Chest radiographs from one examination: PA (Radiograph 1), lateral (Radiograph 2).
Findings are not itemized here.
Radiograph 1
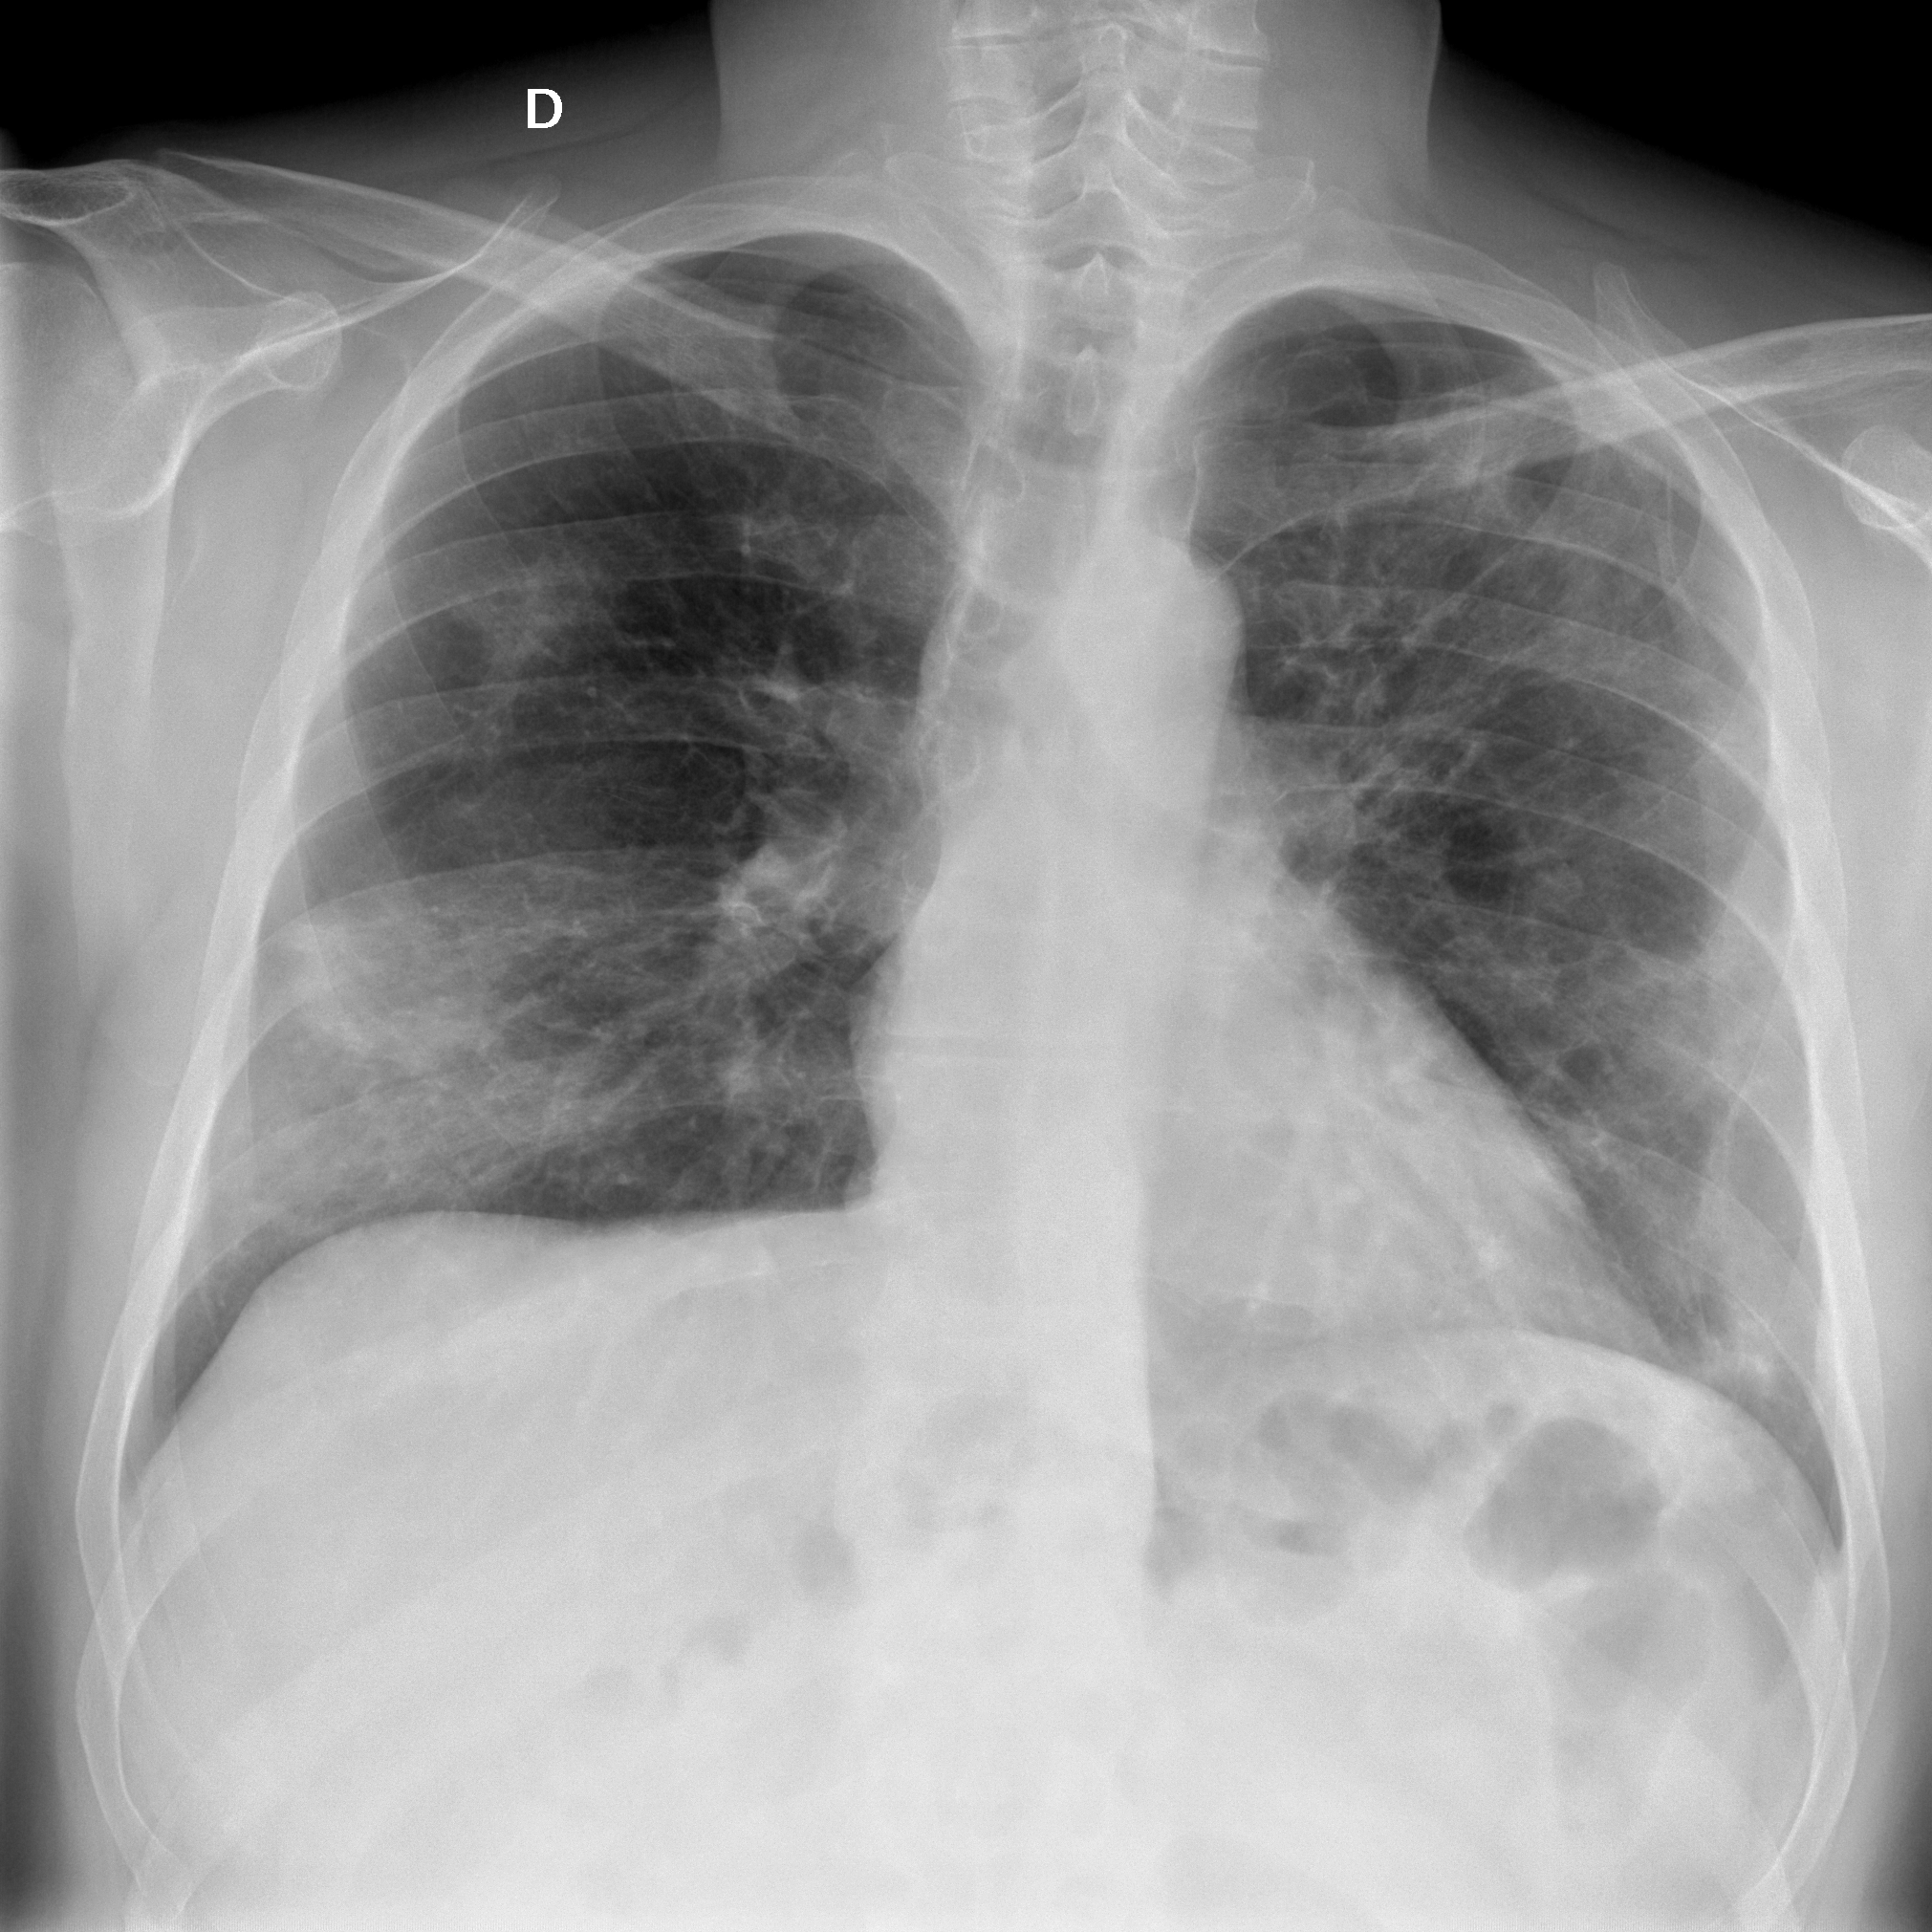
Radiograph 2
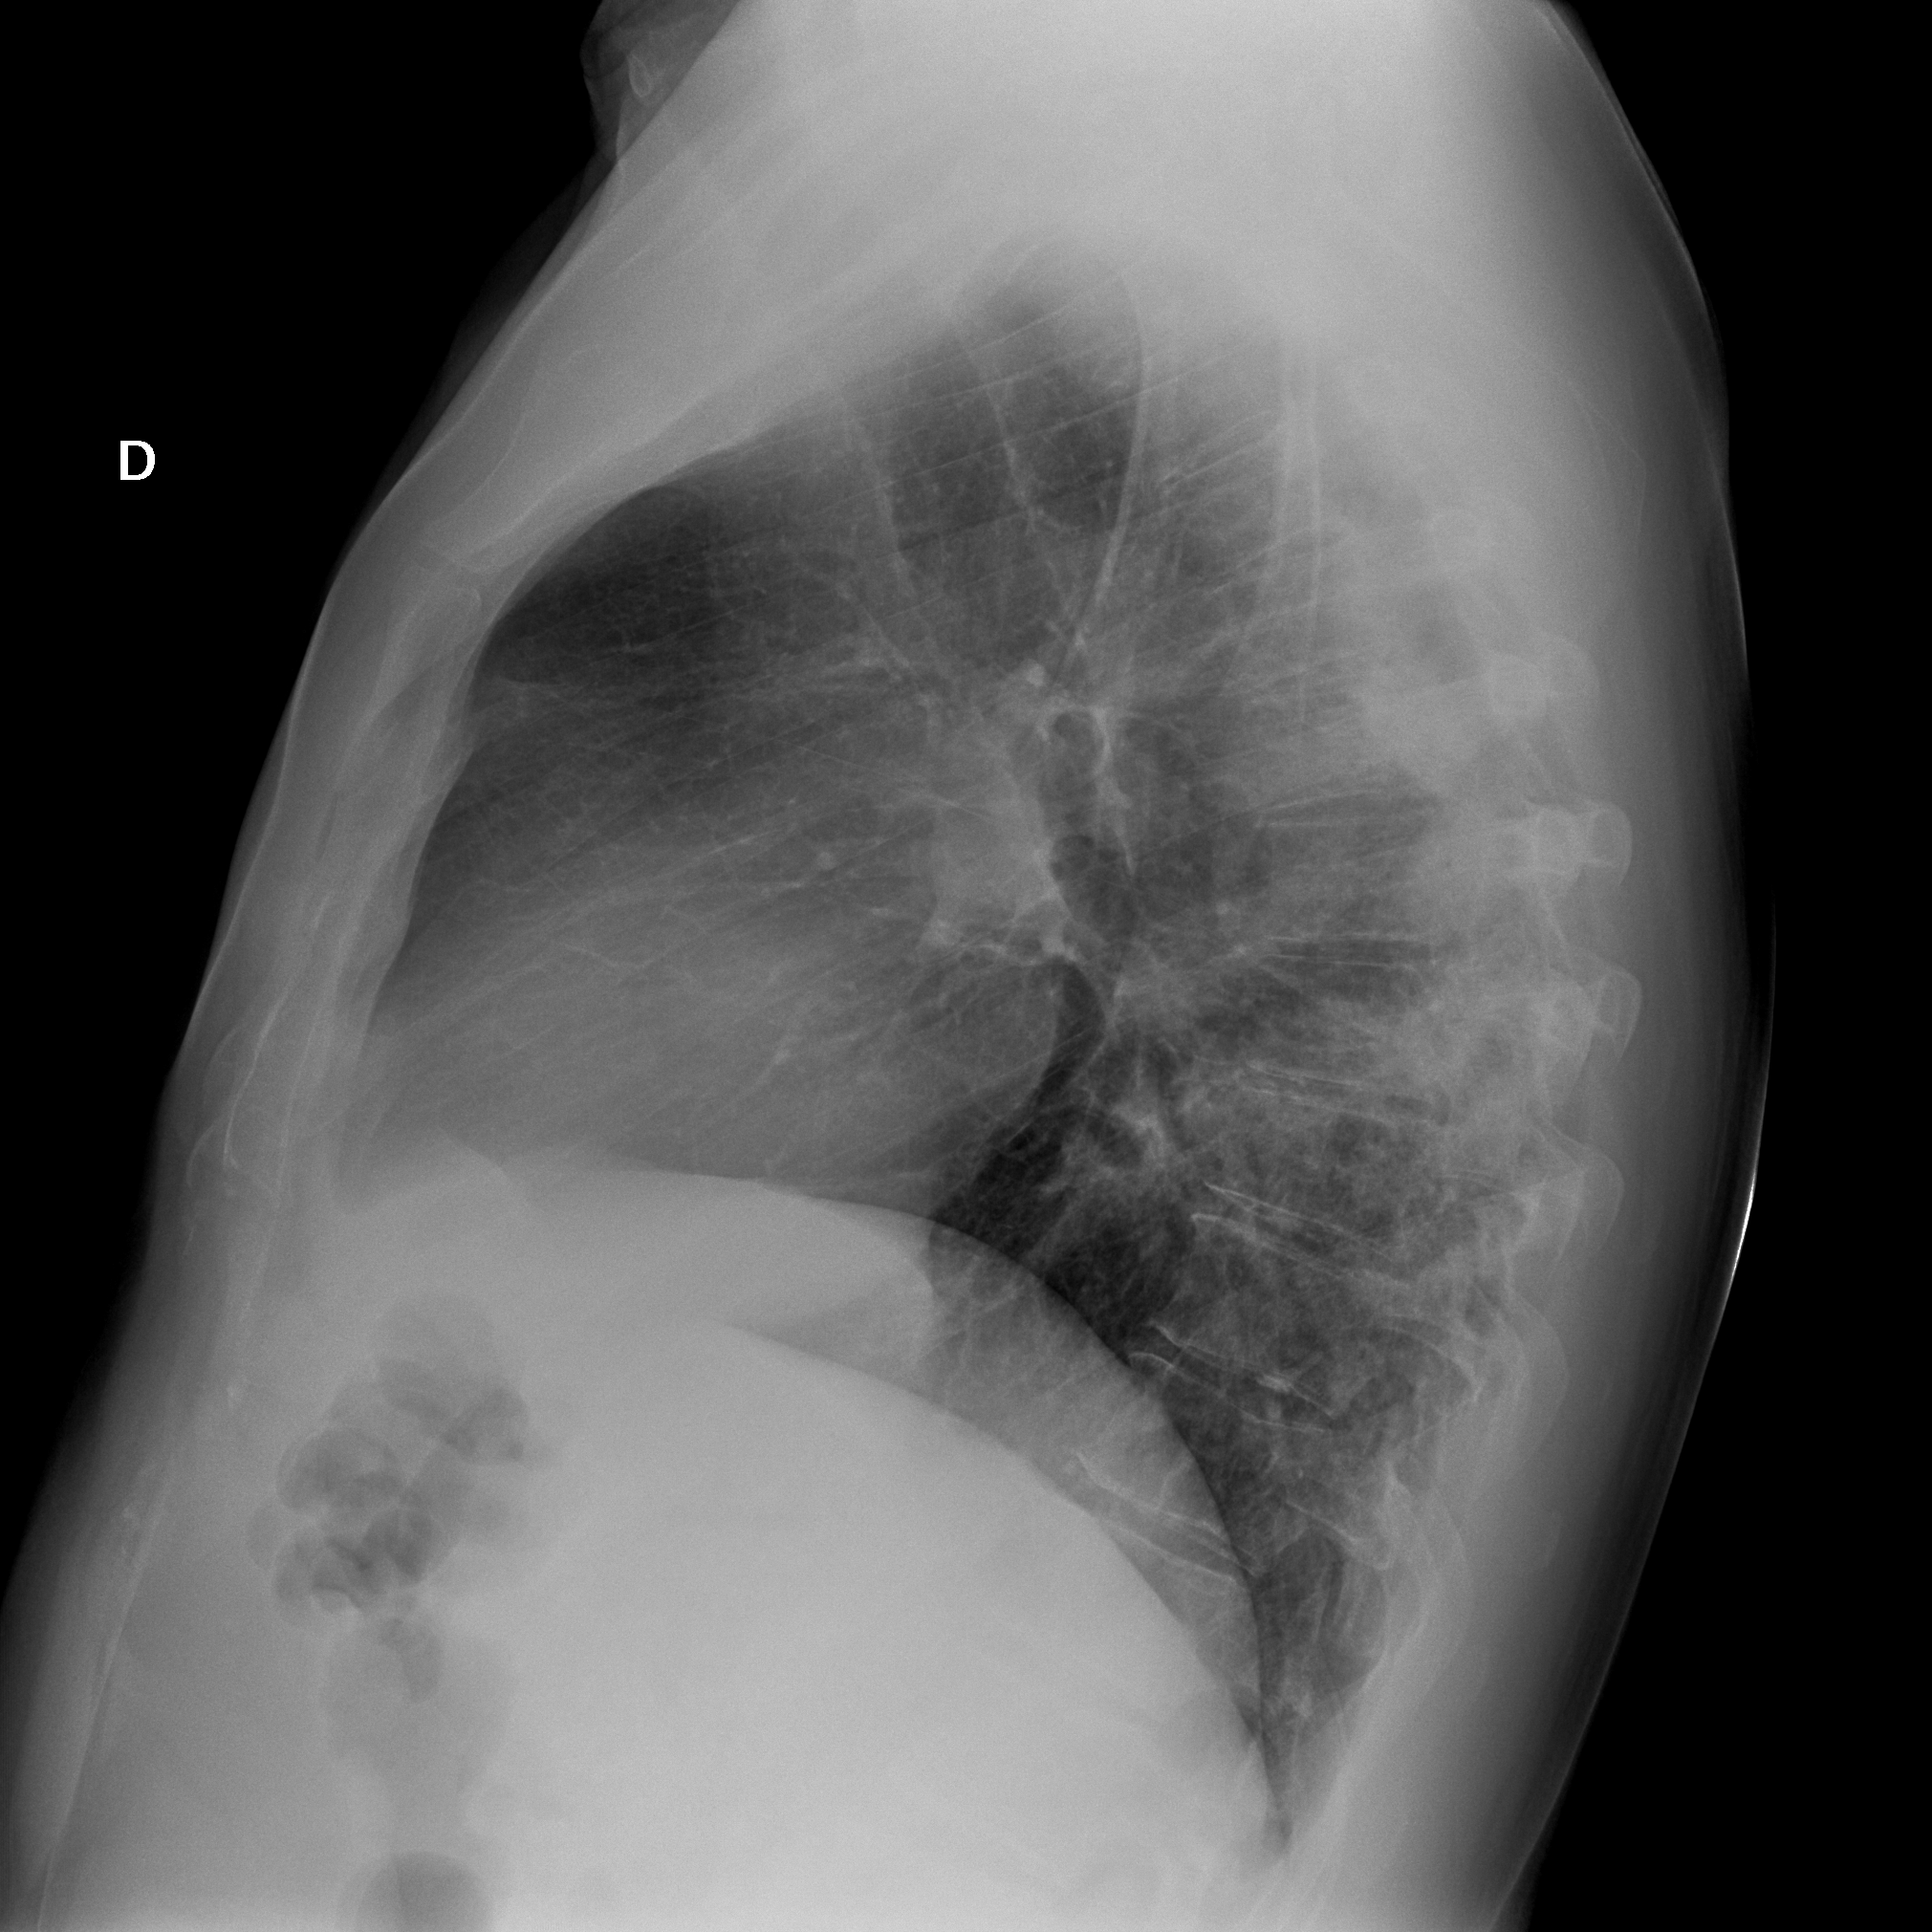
Laboratory testing of a nasopharyngeal swab was positive for SARS-CoV-2.